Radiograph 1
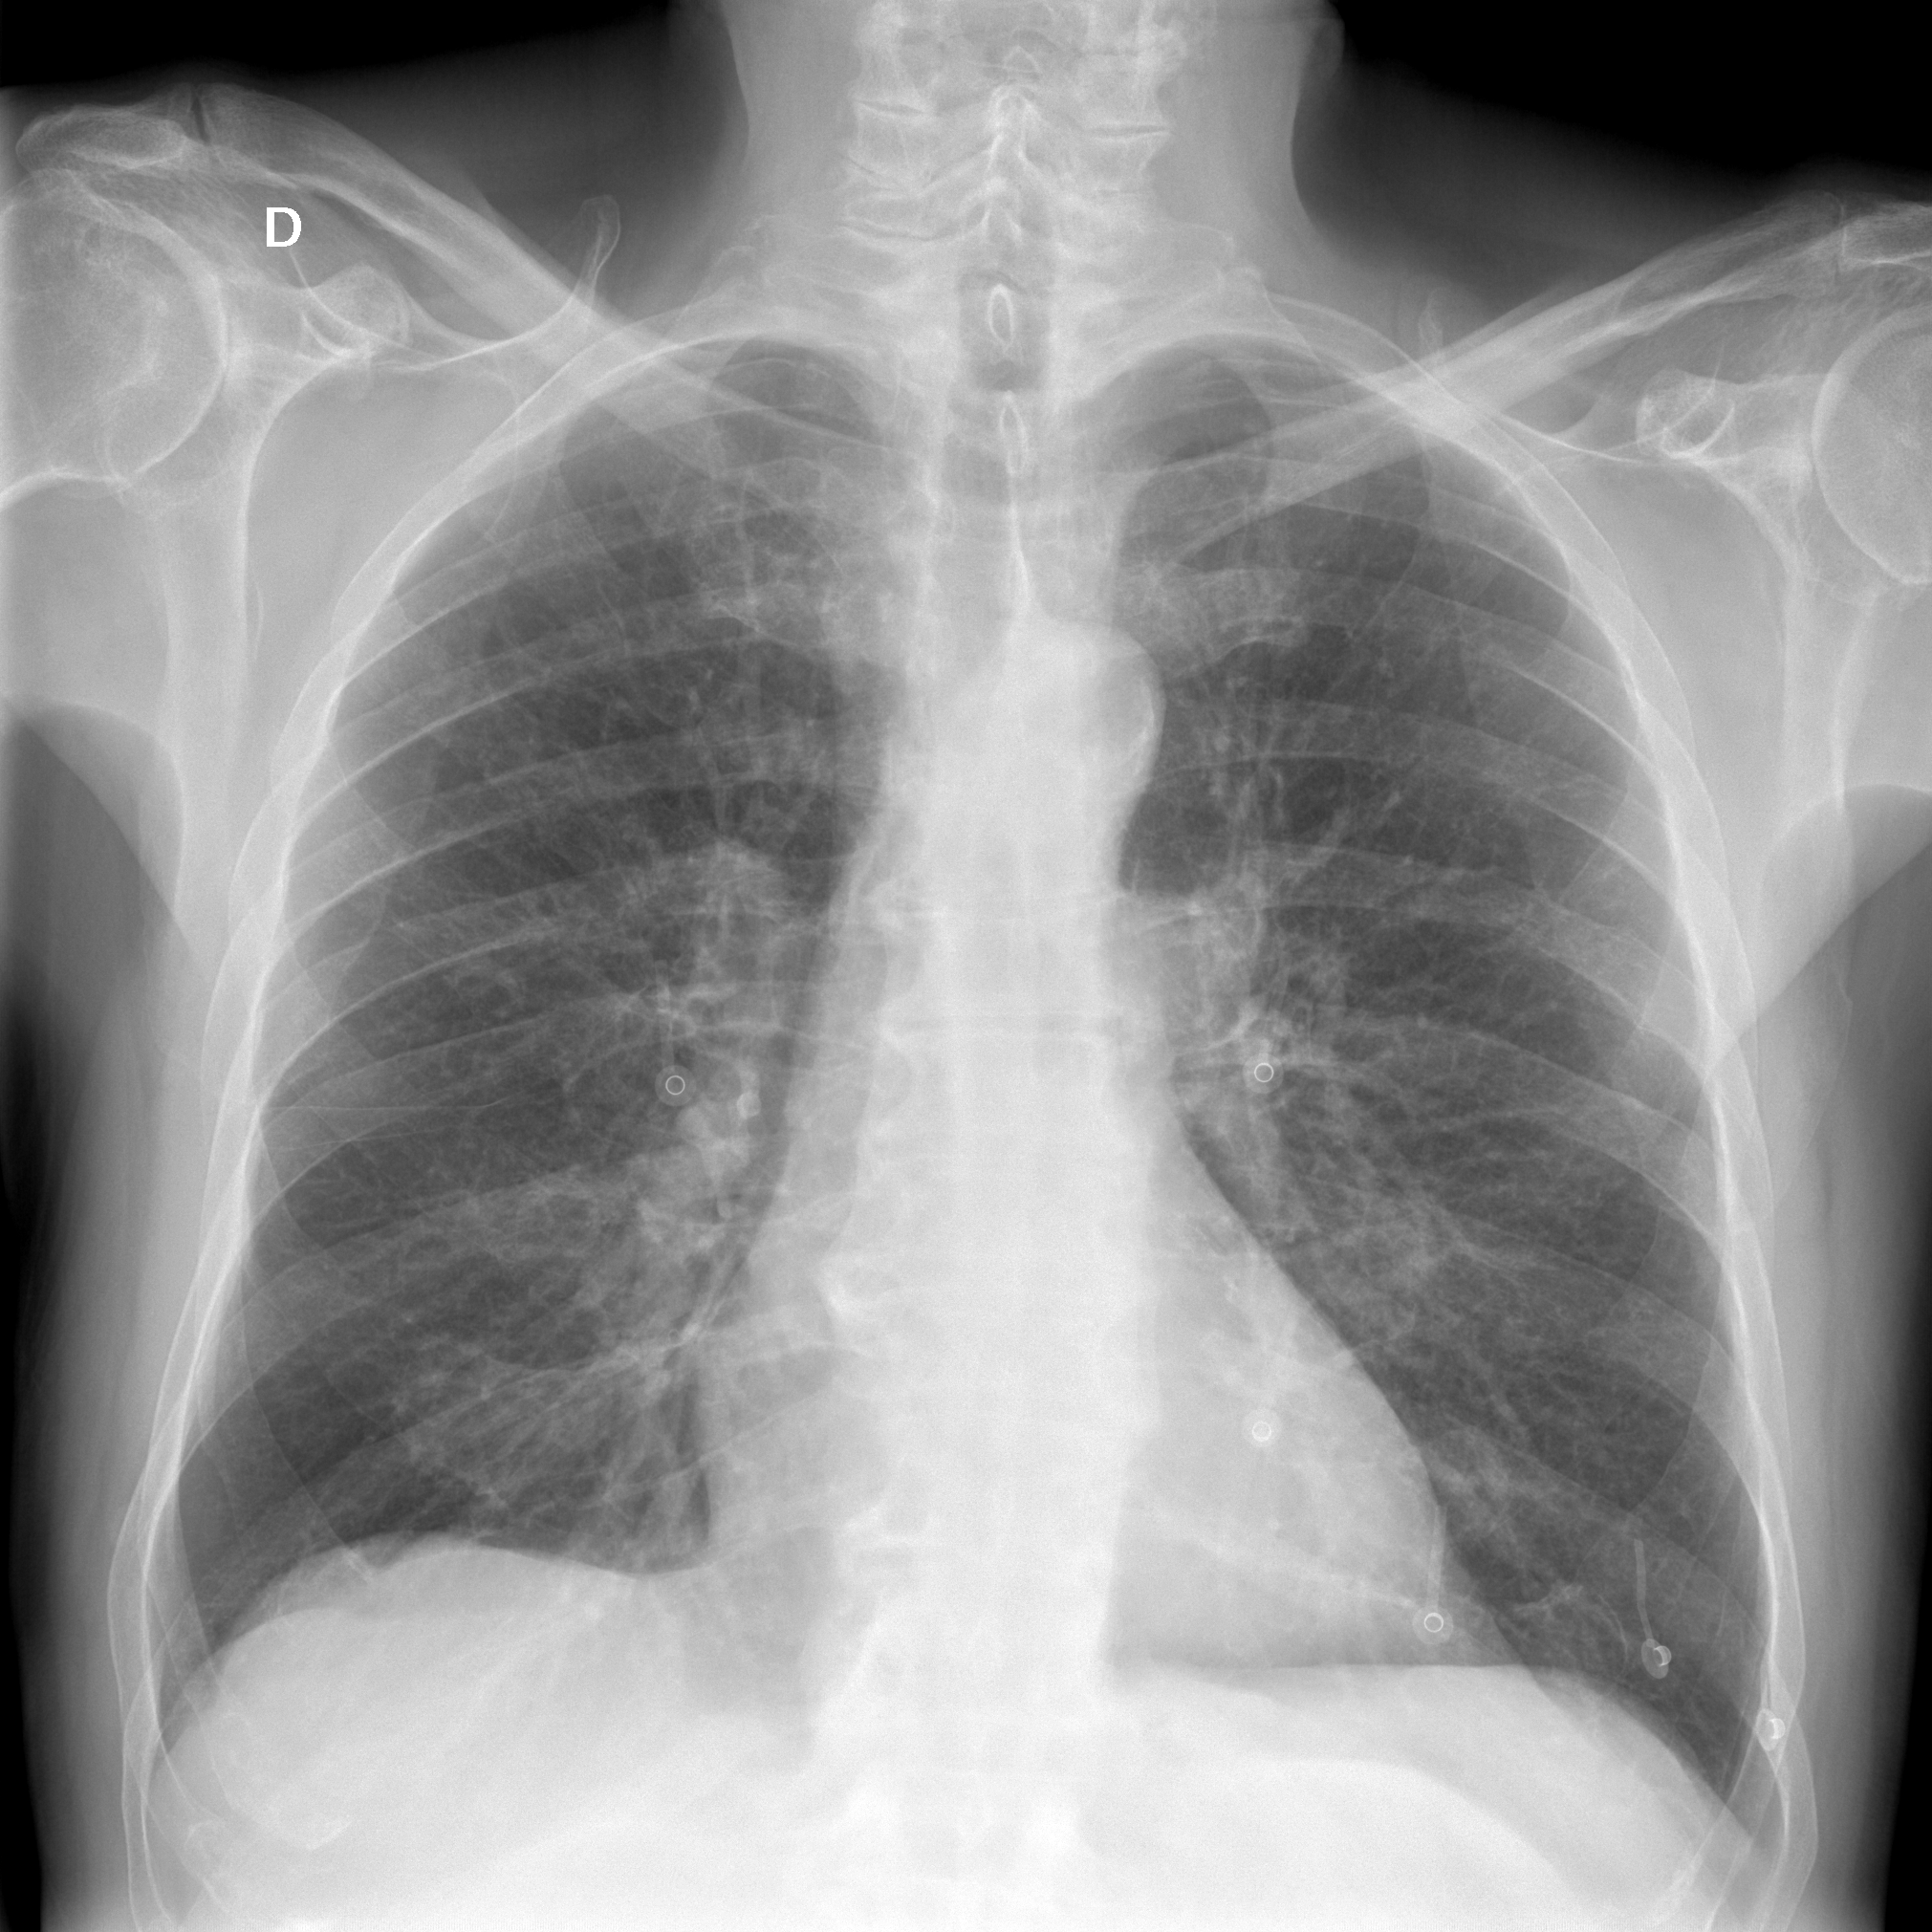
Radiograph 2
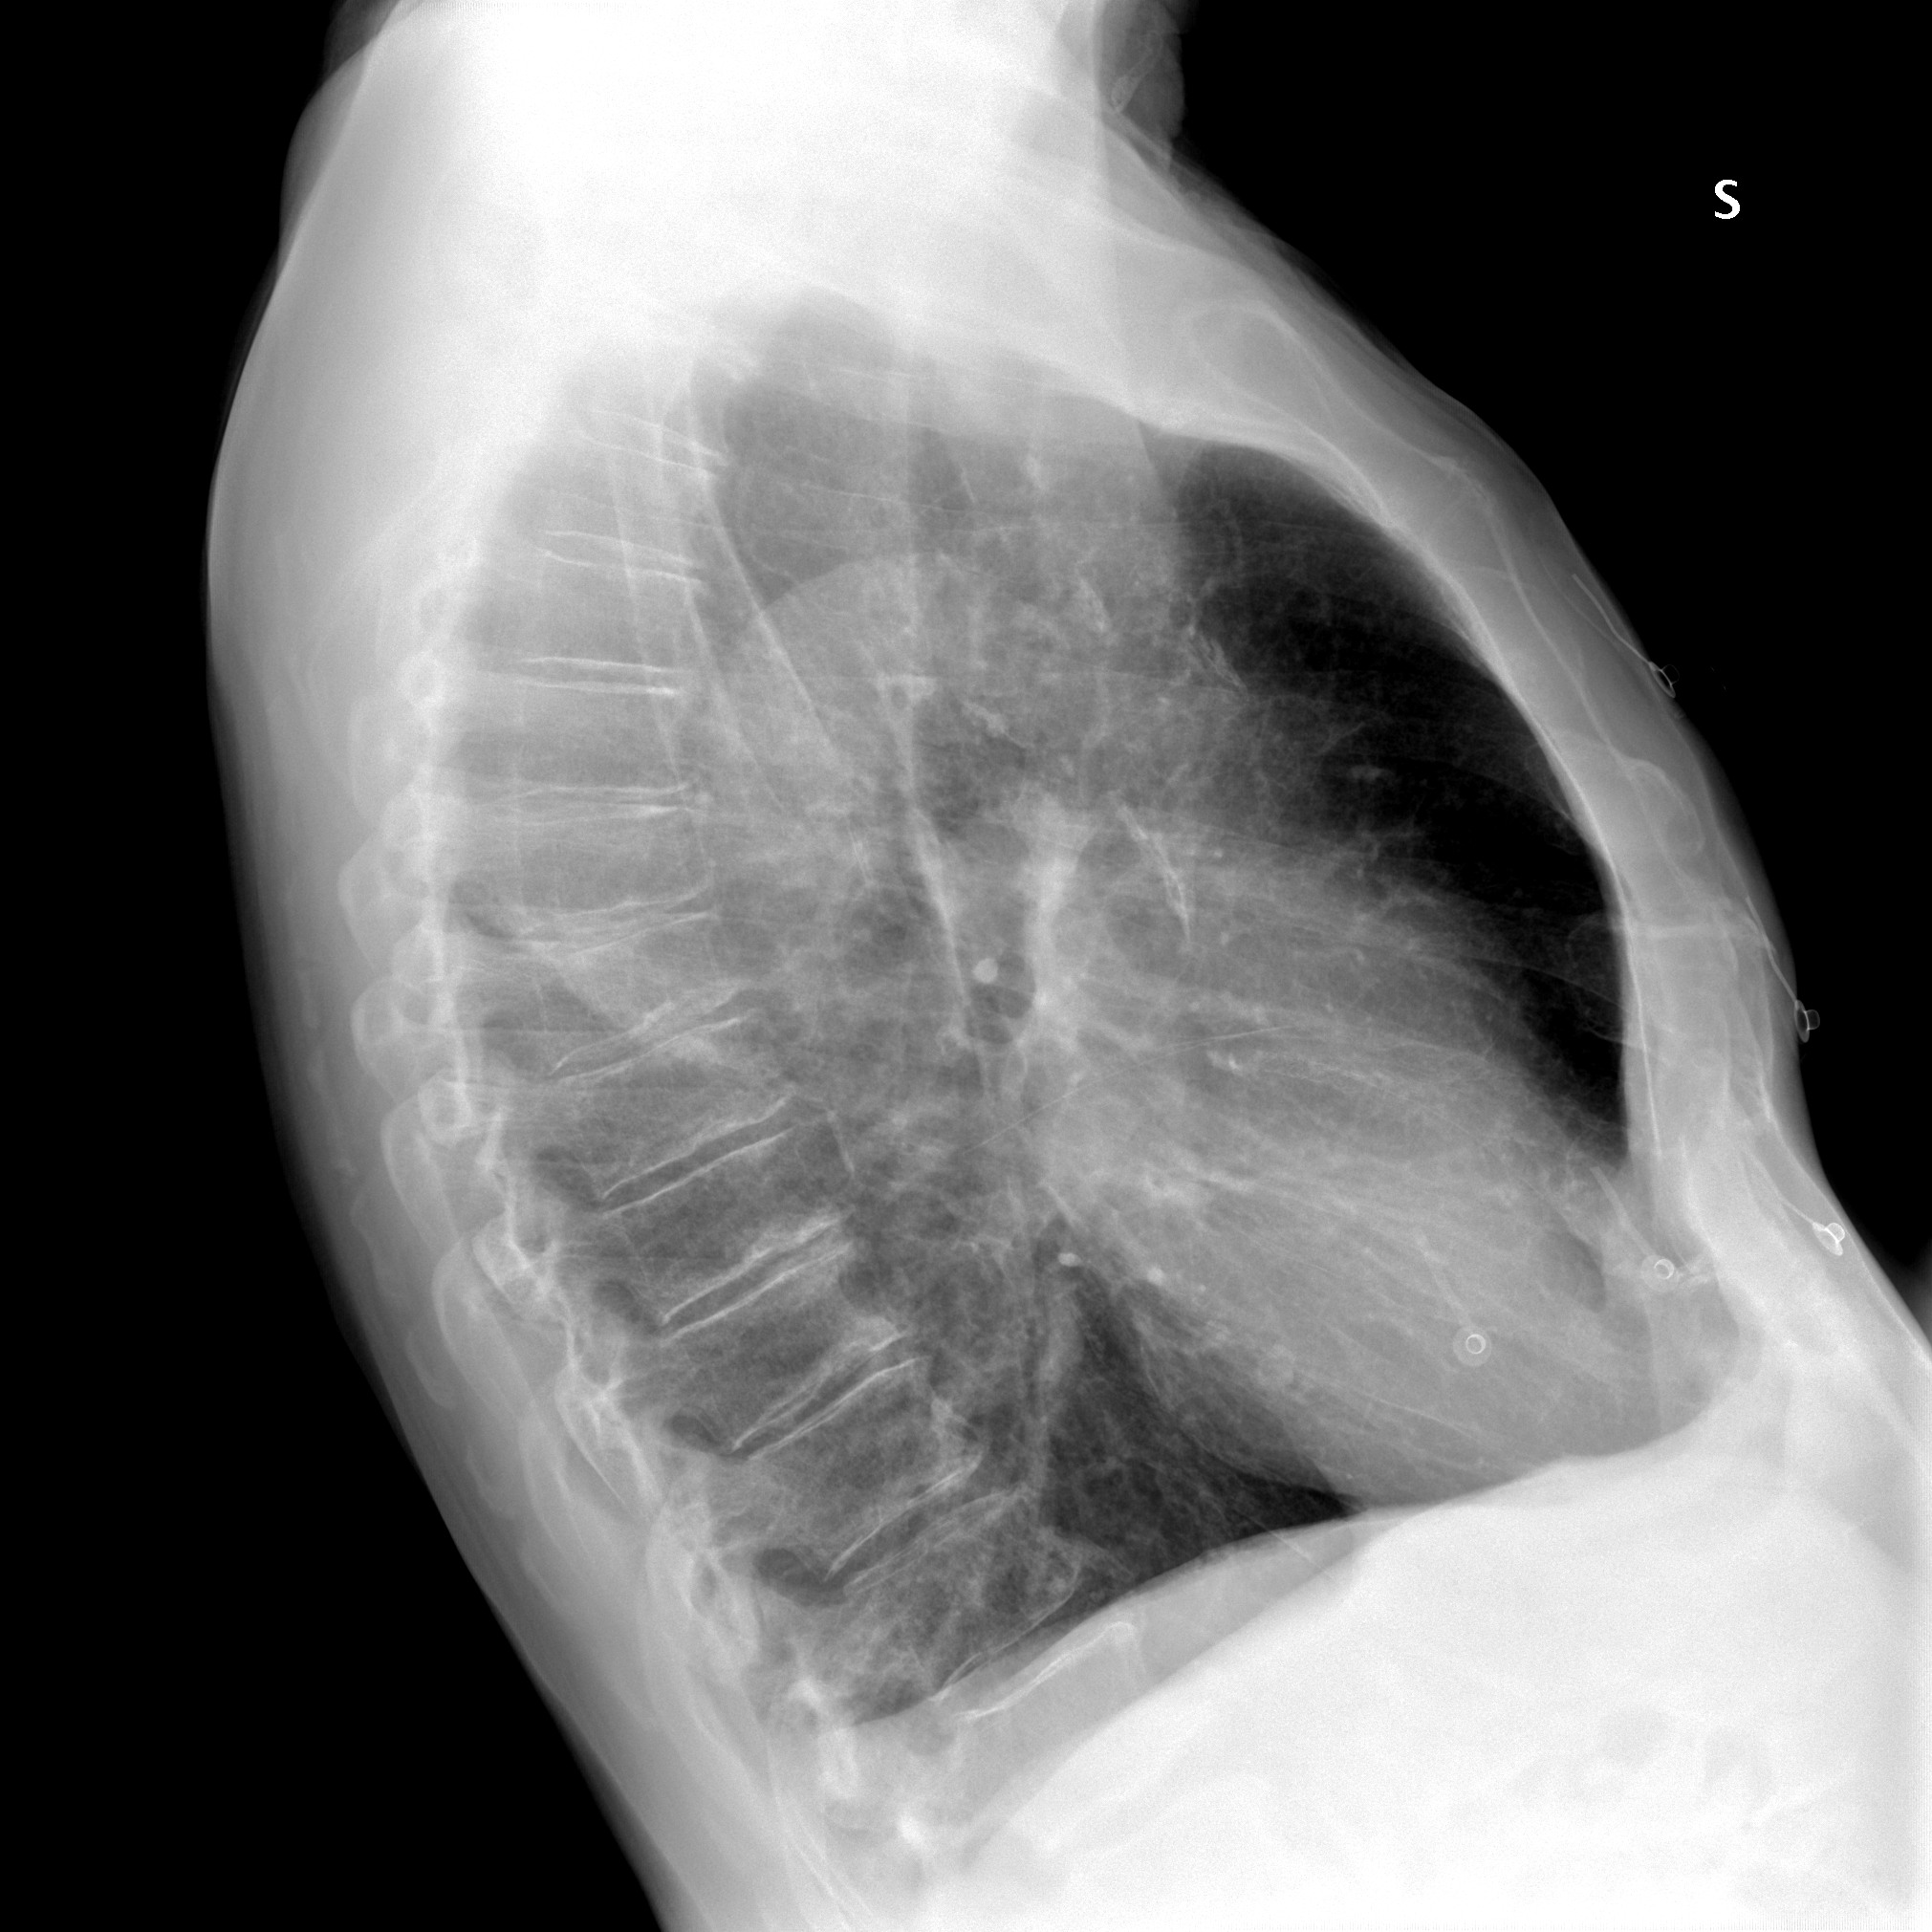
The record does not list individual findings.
Examination: CXR
Projection: PA (Radiograph 1), lateral (Radiograph 2)
COVID-19 swab: negative
Recorded assessment: no apparent lung pathology